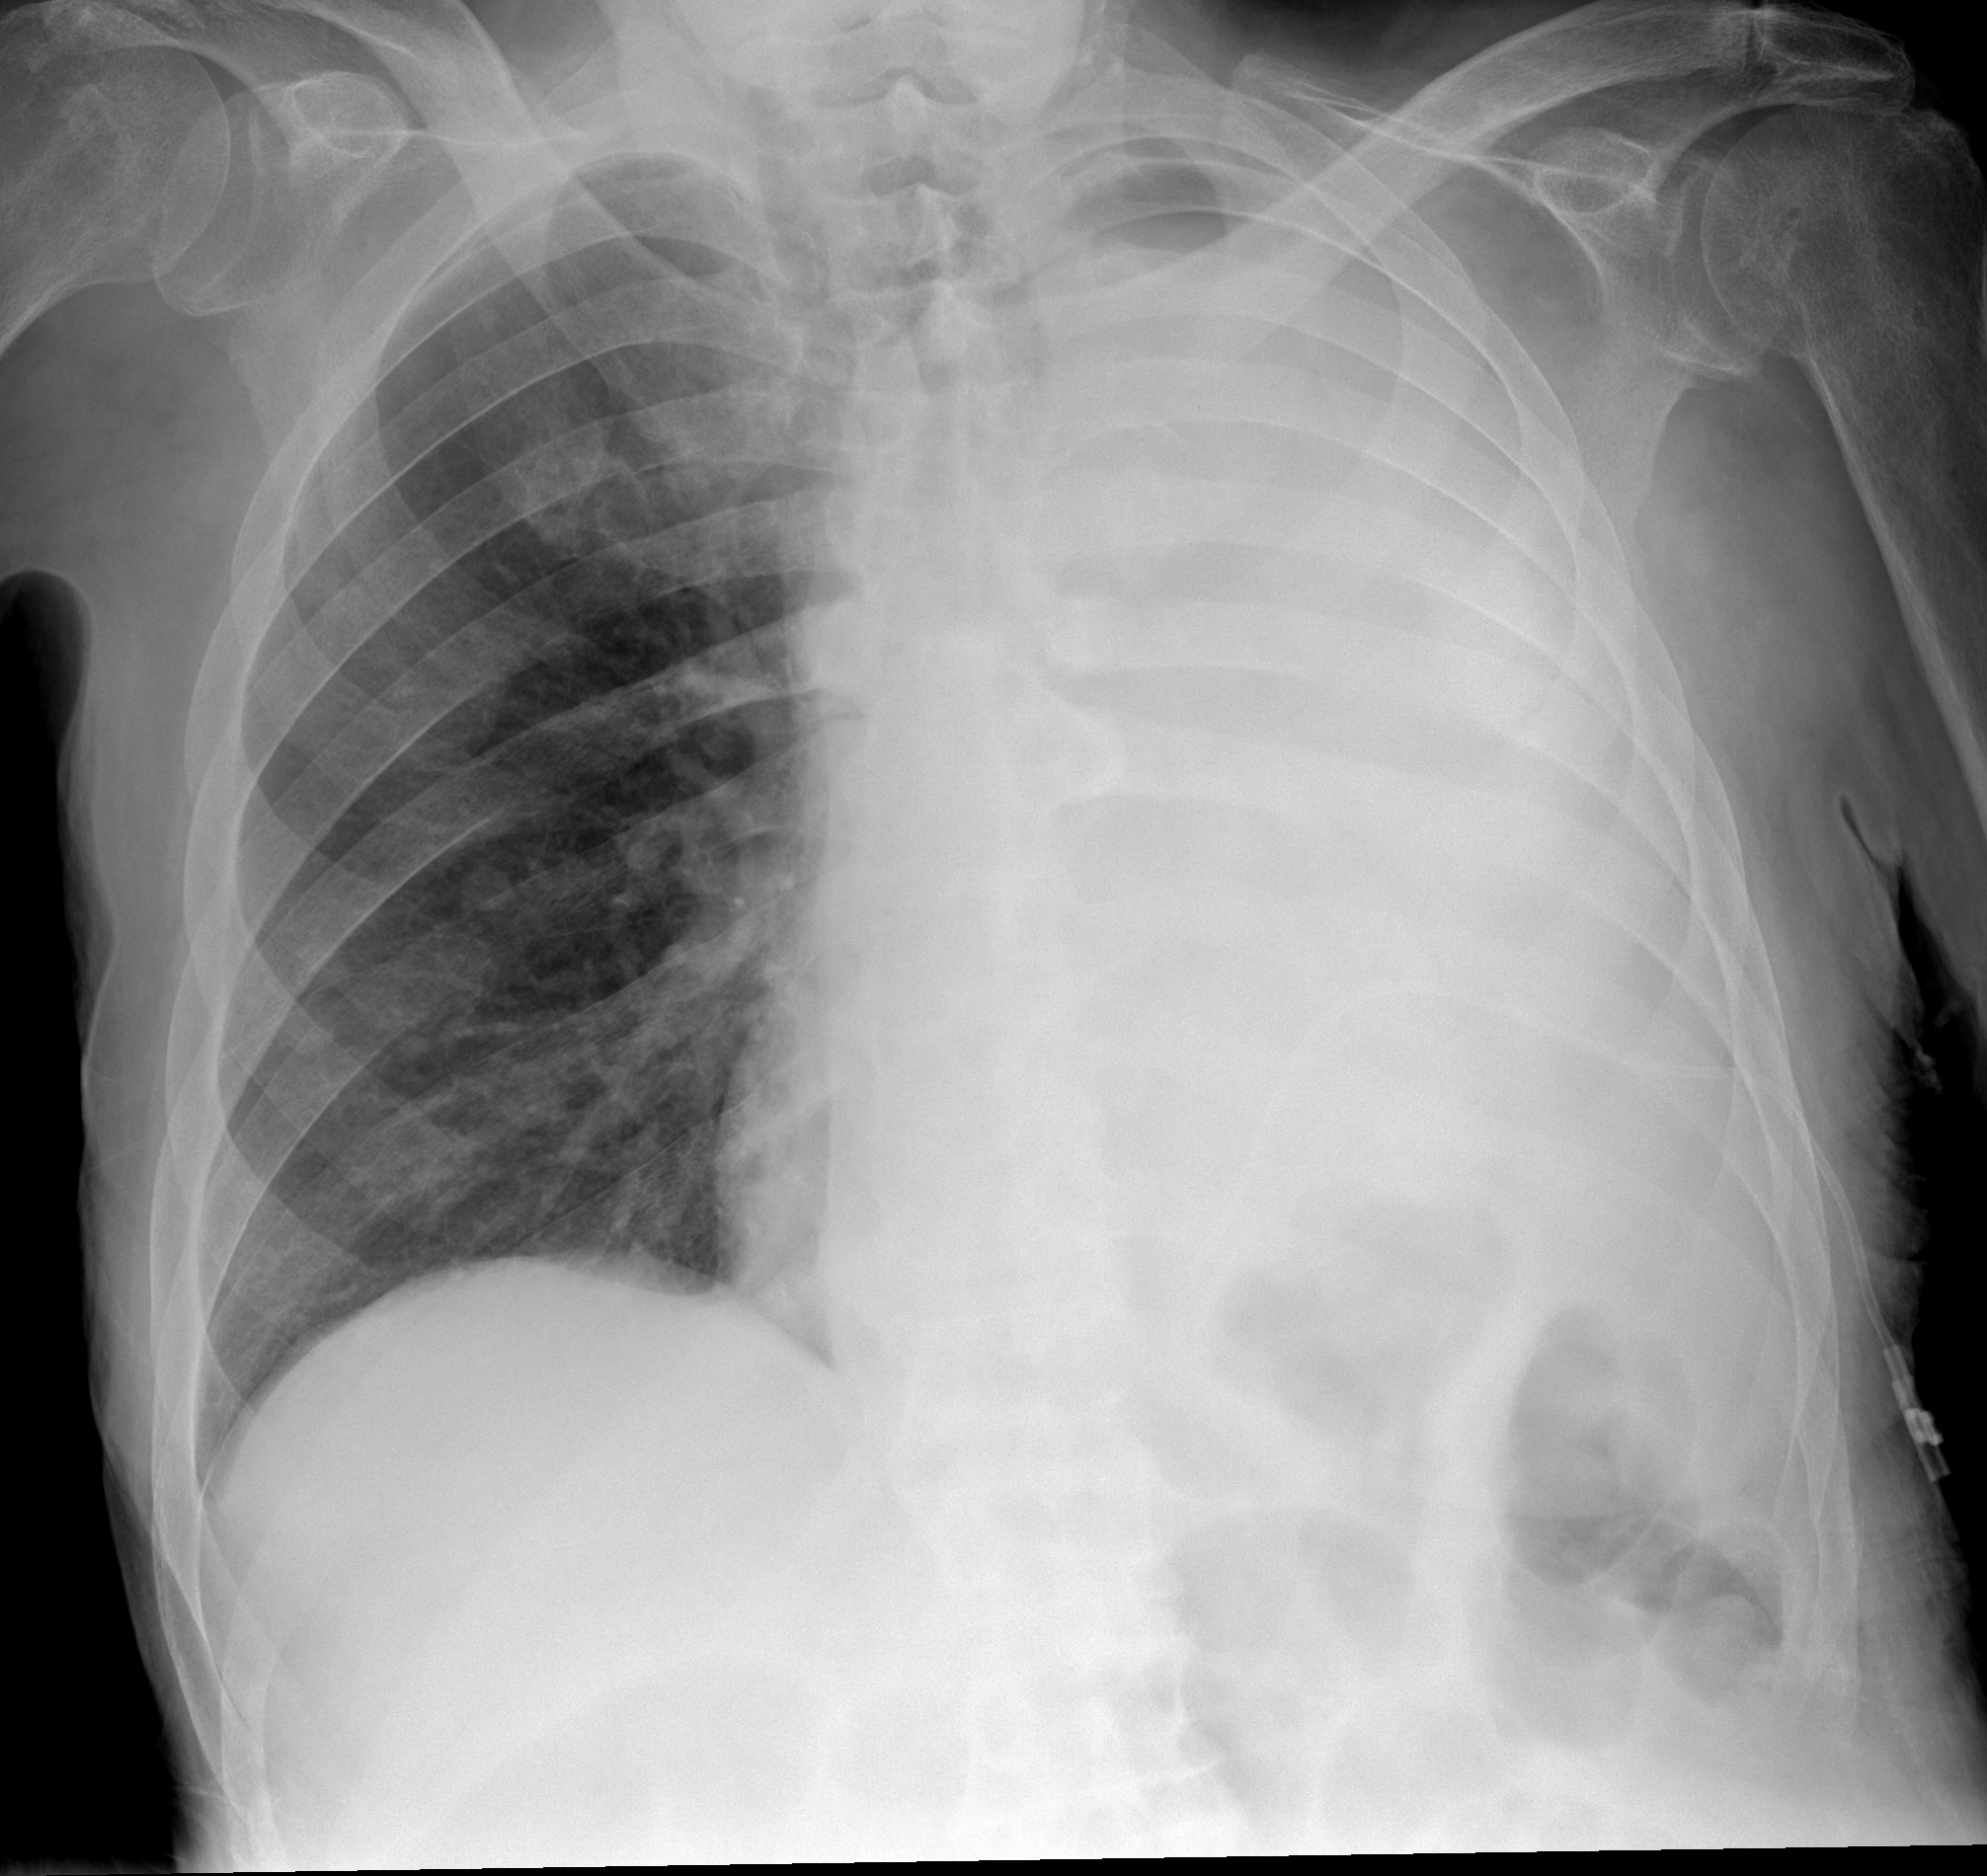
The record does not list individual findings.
Examination: CXR
Projection: AP
COVID-19 swab: negative (virus not detected)
Recorded assessment: abnormal finding present